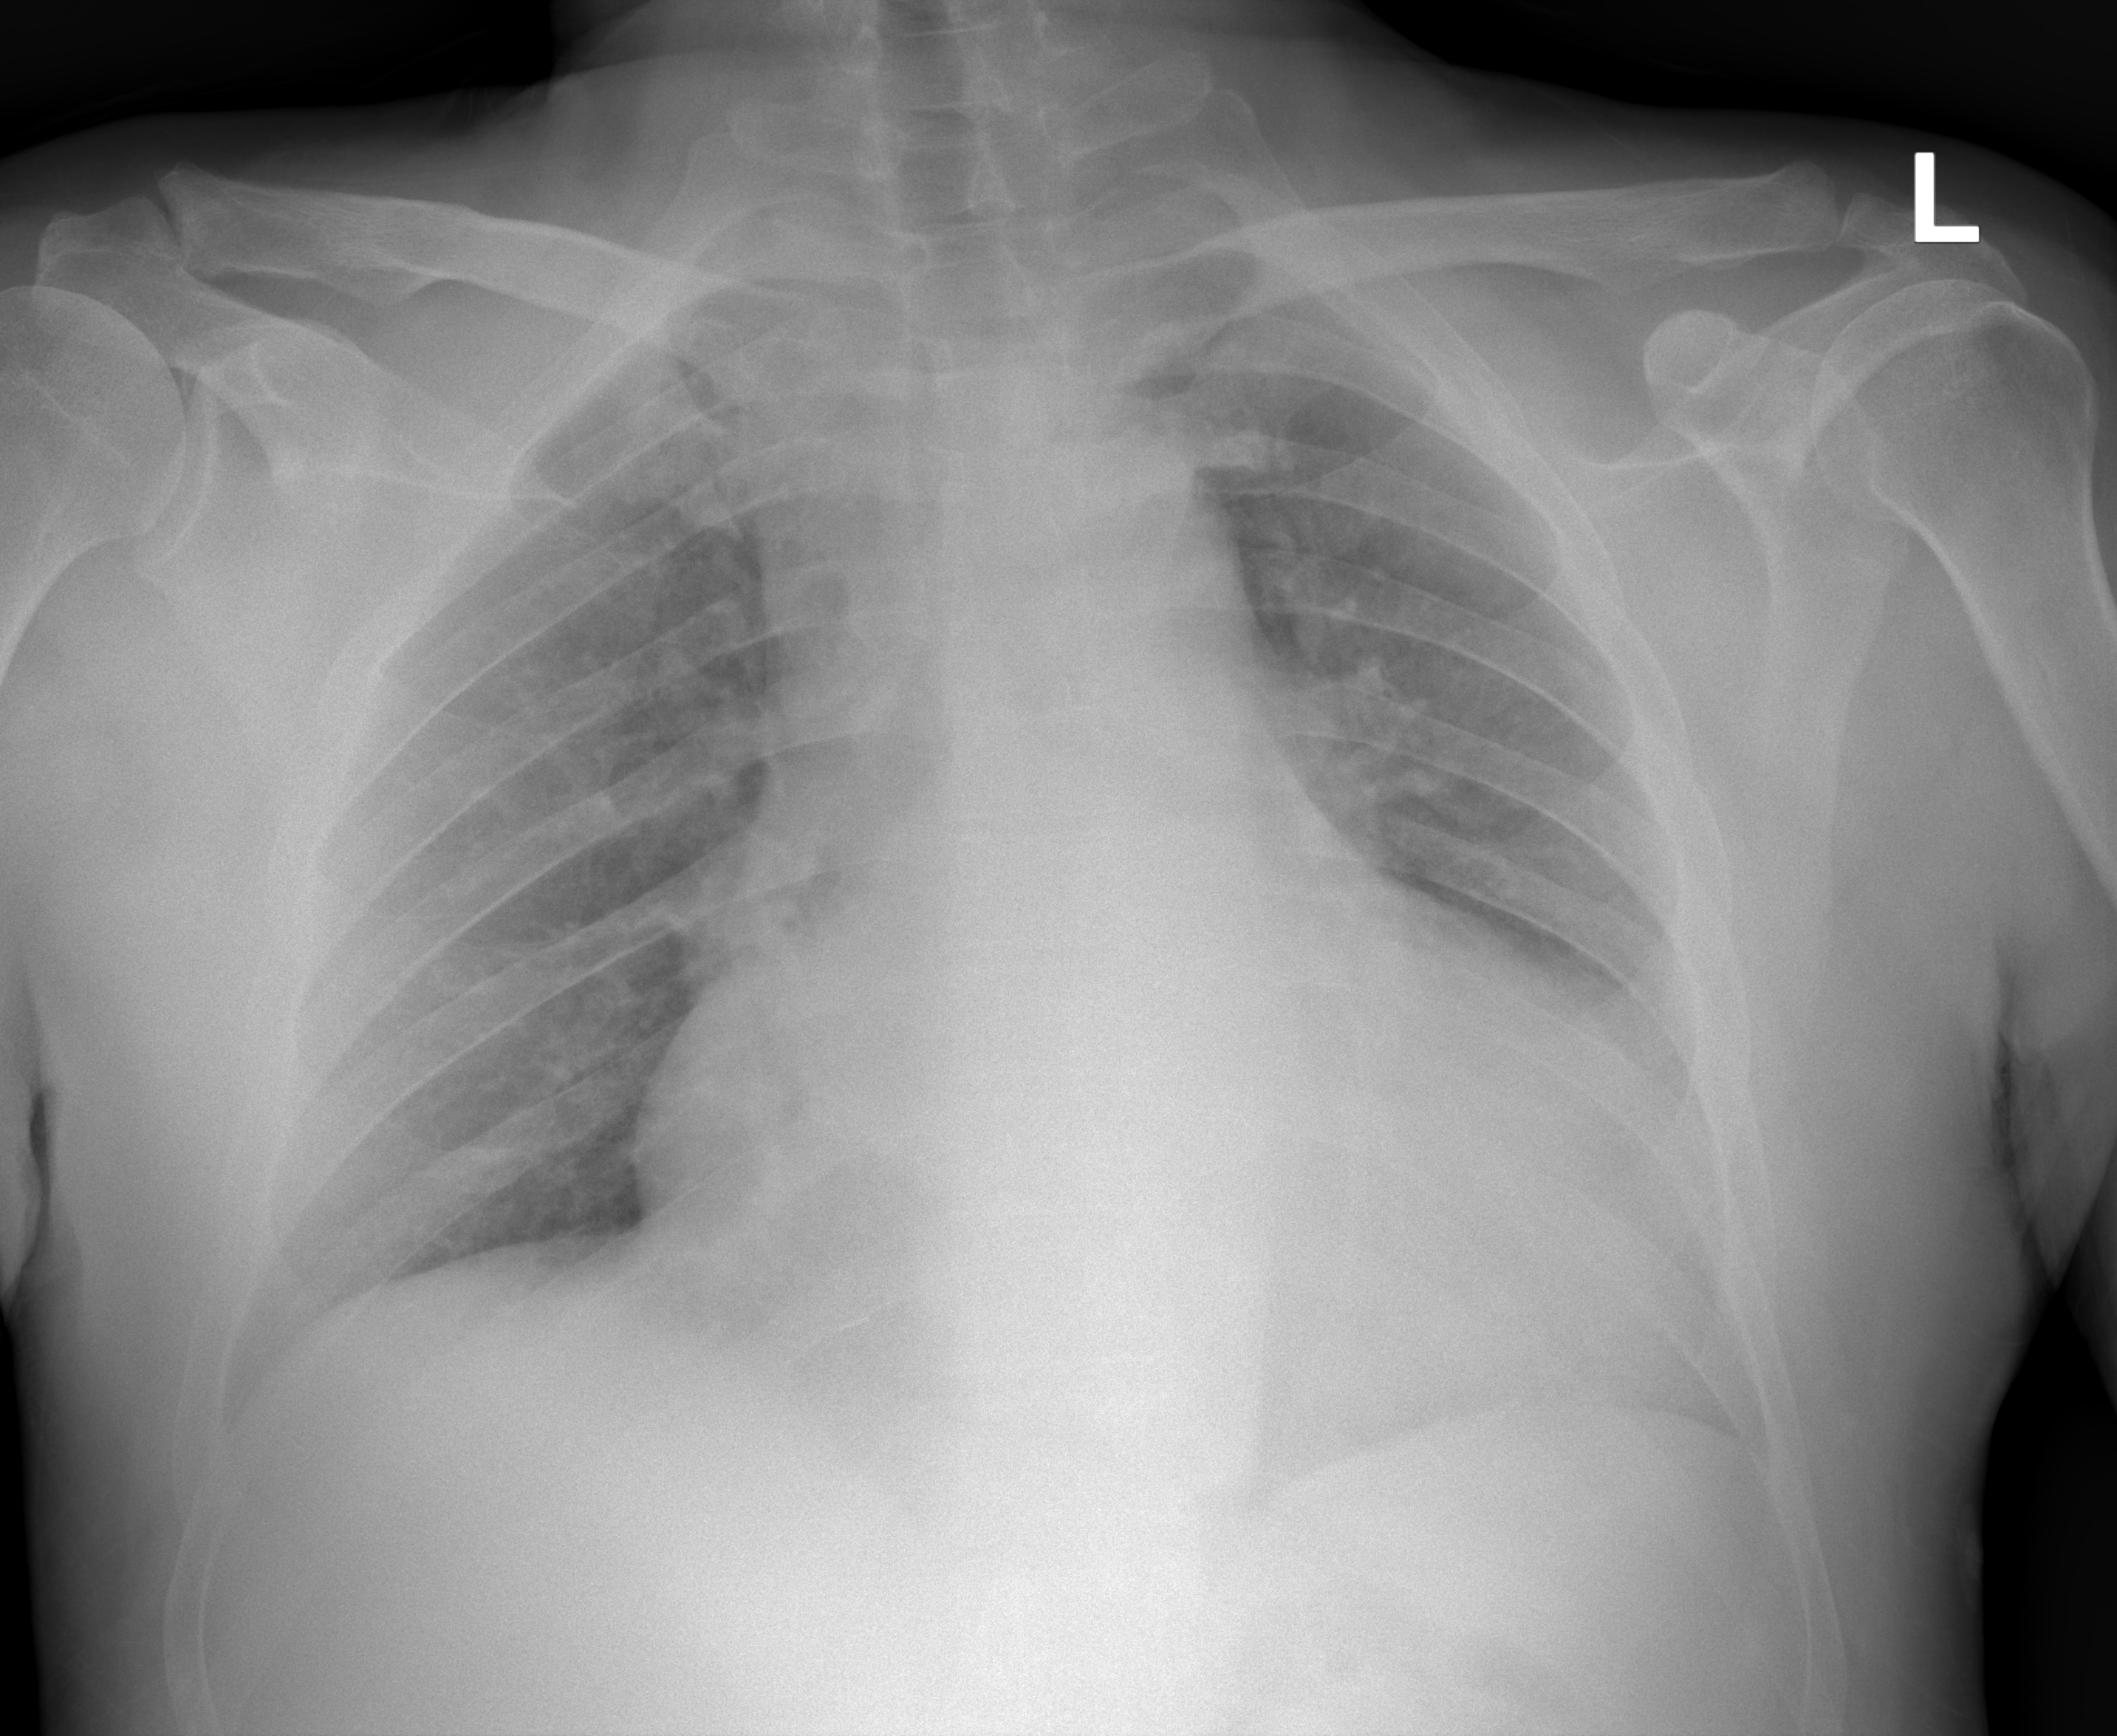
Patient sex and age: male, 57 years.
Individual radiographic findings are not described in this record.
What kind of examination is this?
Examination: chest radiograph, single AP view.
The patient's COVID-19 swab test came back positive.